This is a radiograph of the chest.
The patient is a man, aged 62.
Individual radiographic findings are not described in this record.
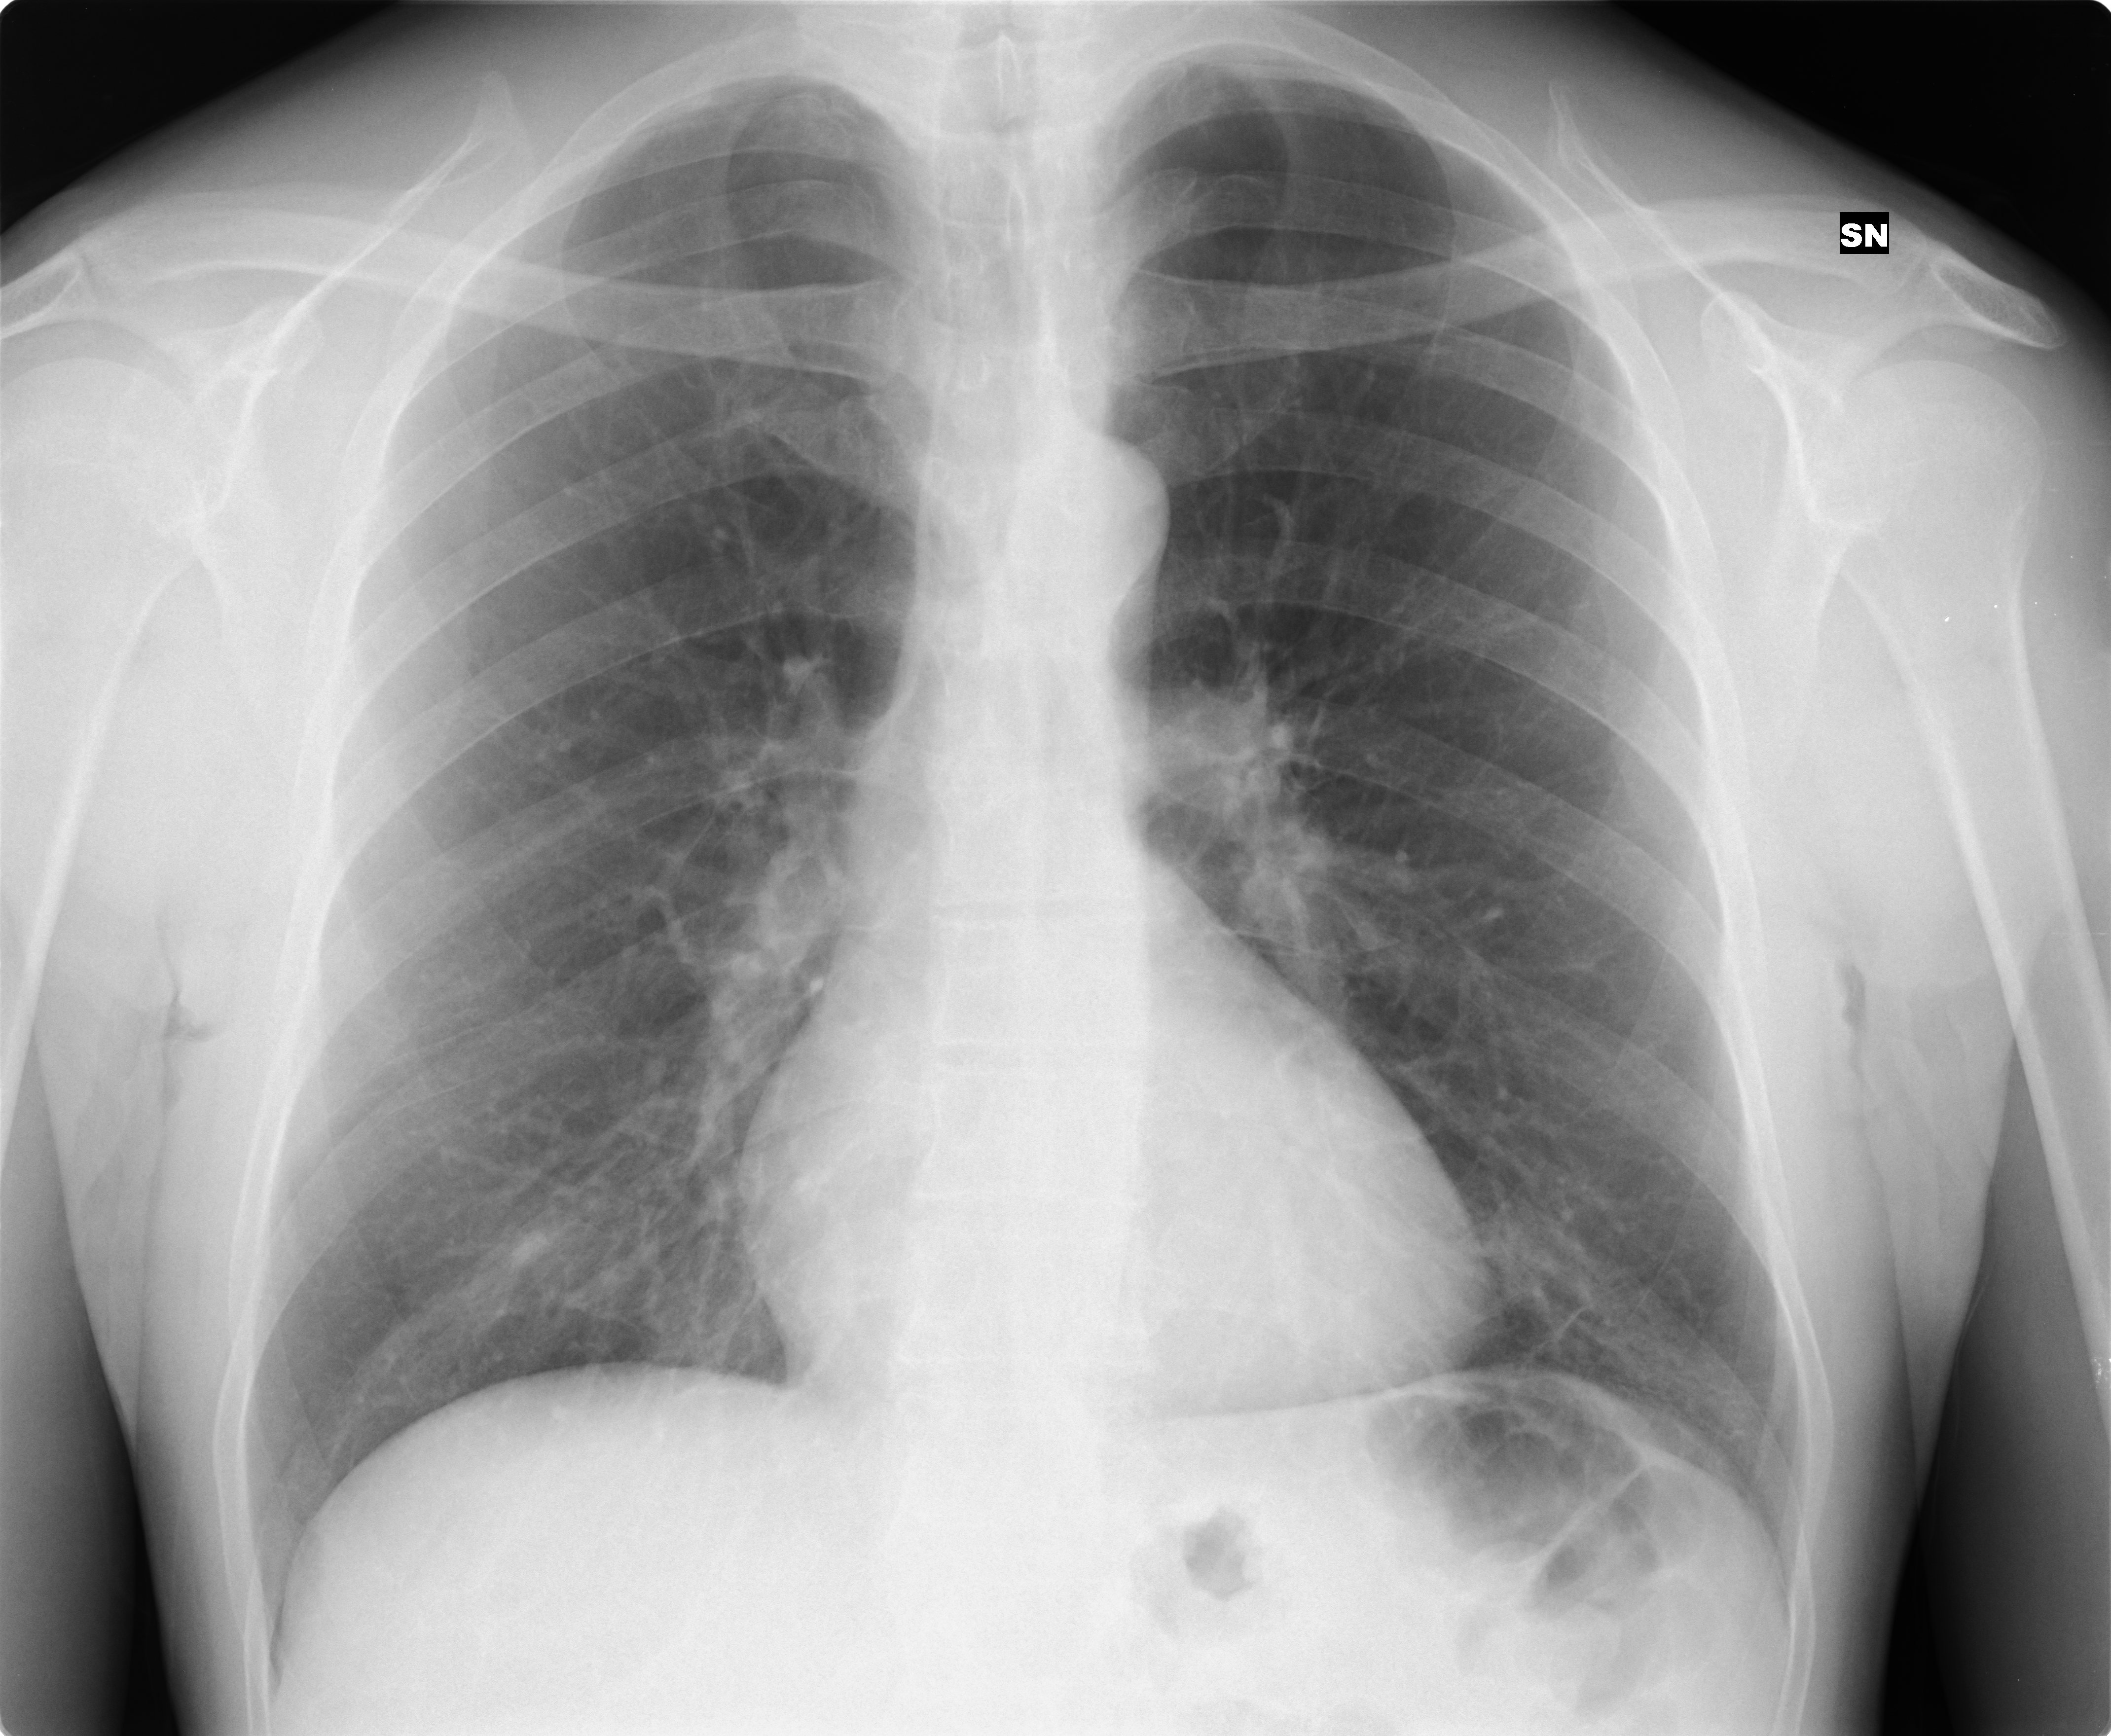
The patient's COVID-19 swab test came back positive.
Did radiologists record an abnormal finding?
Yes. On radiologist review, at least one radiological finding was present.